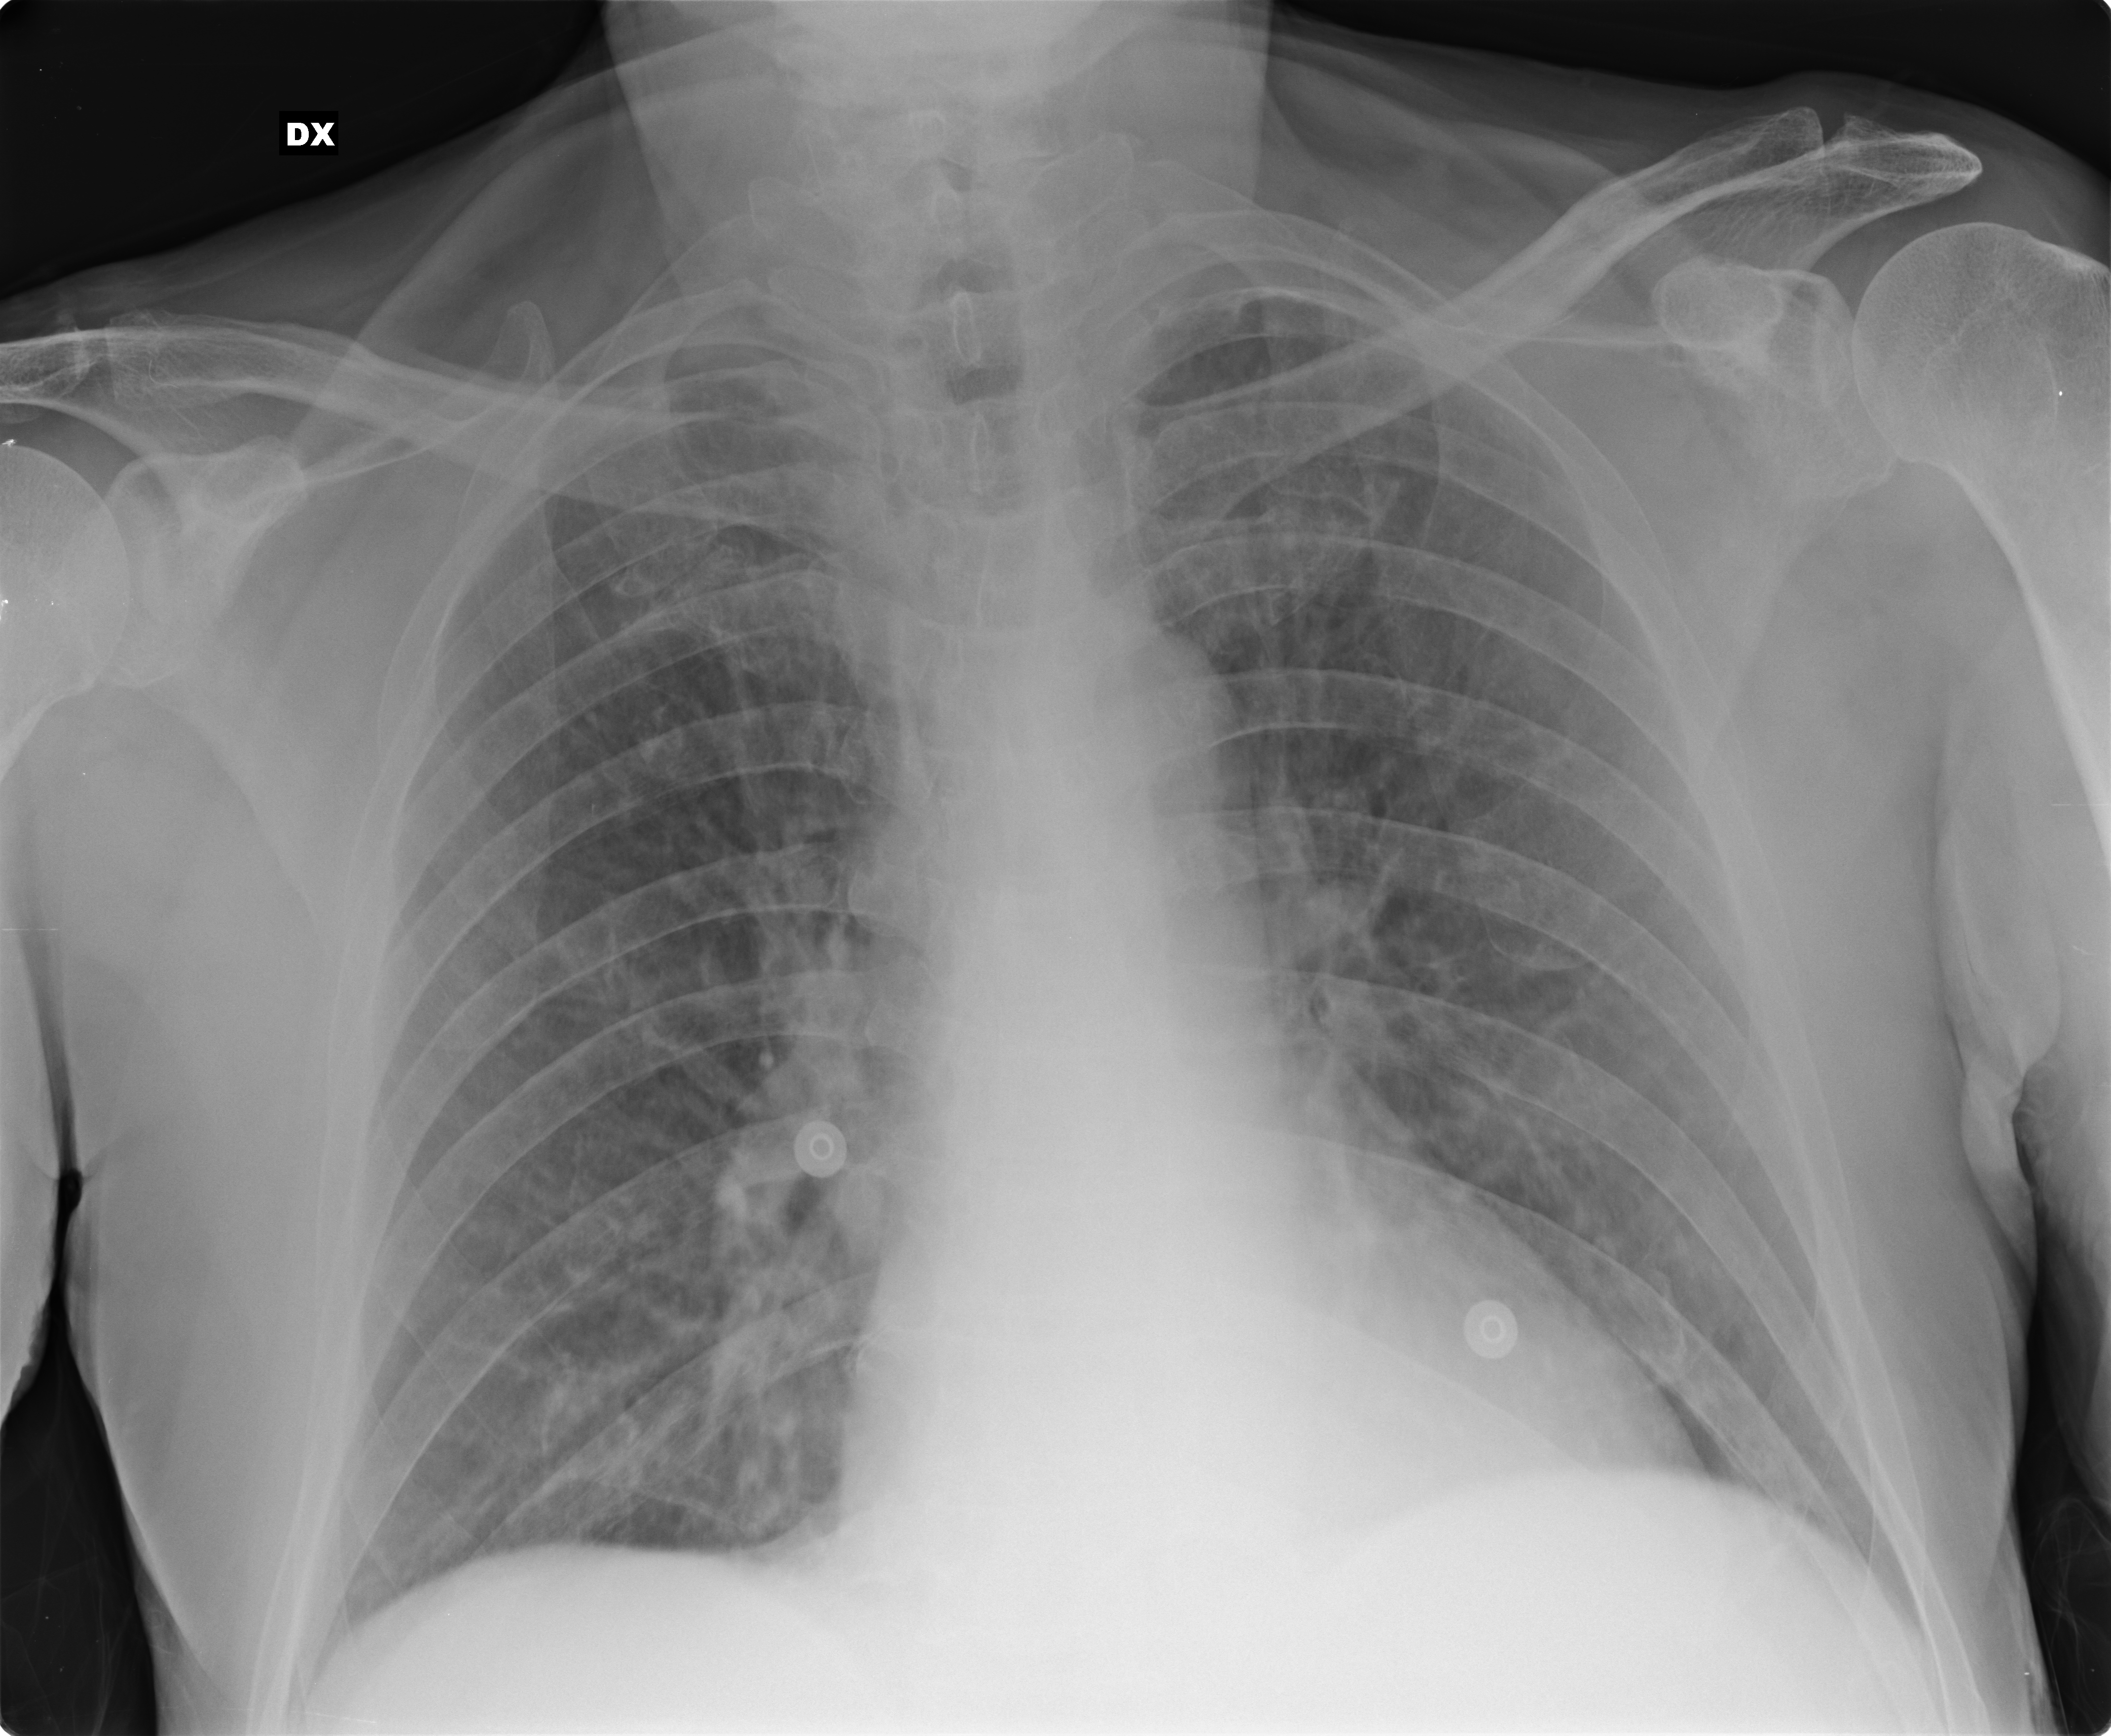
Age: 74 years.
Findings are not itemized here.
Study: chest X-ray
Patient sex: male
Radiologists' label: no apparent lung pathology
SARS-CoV-2 swab result: positive (virus detected)